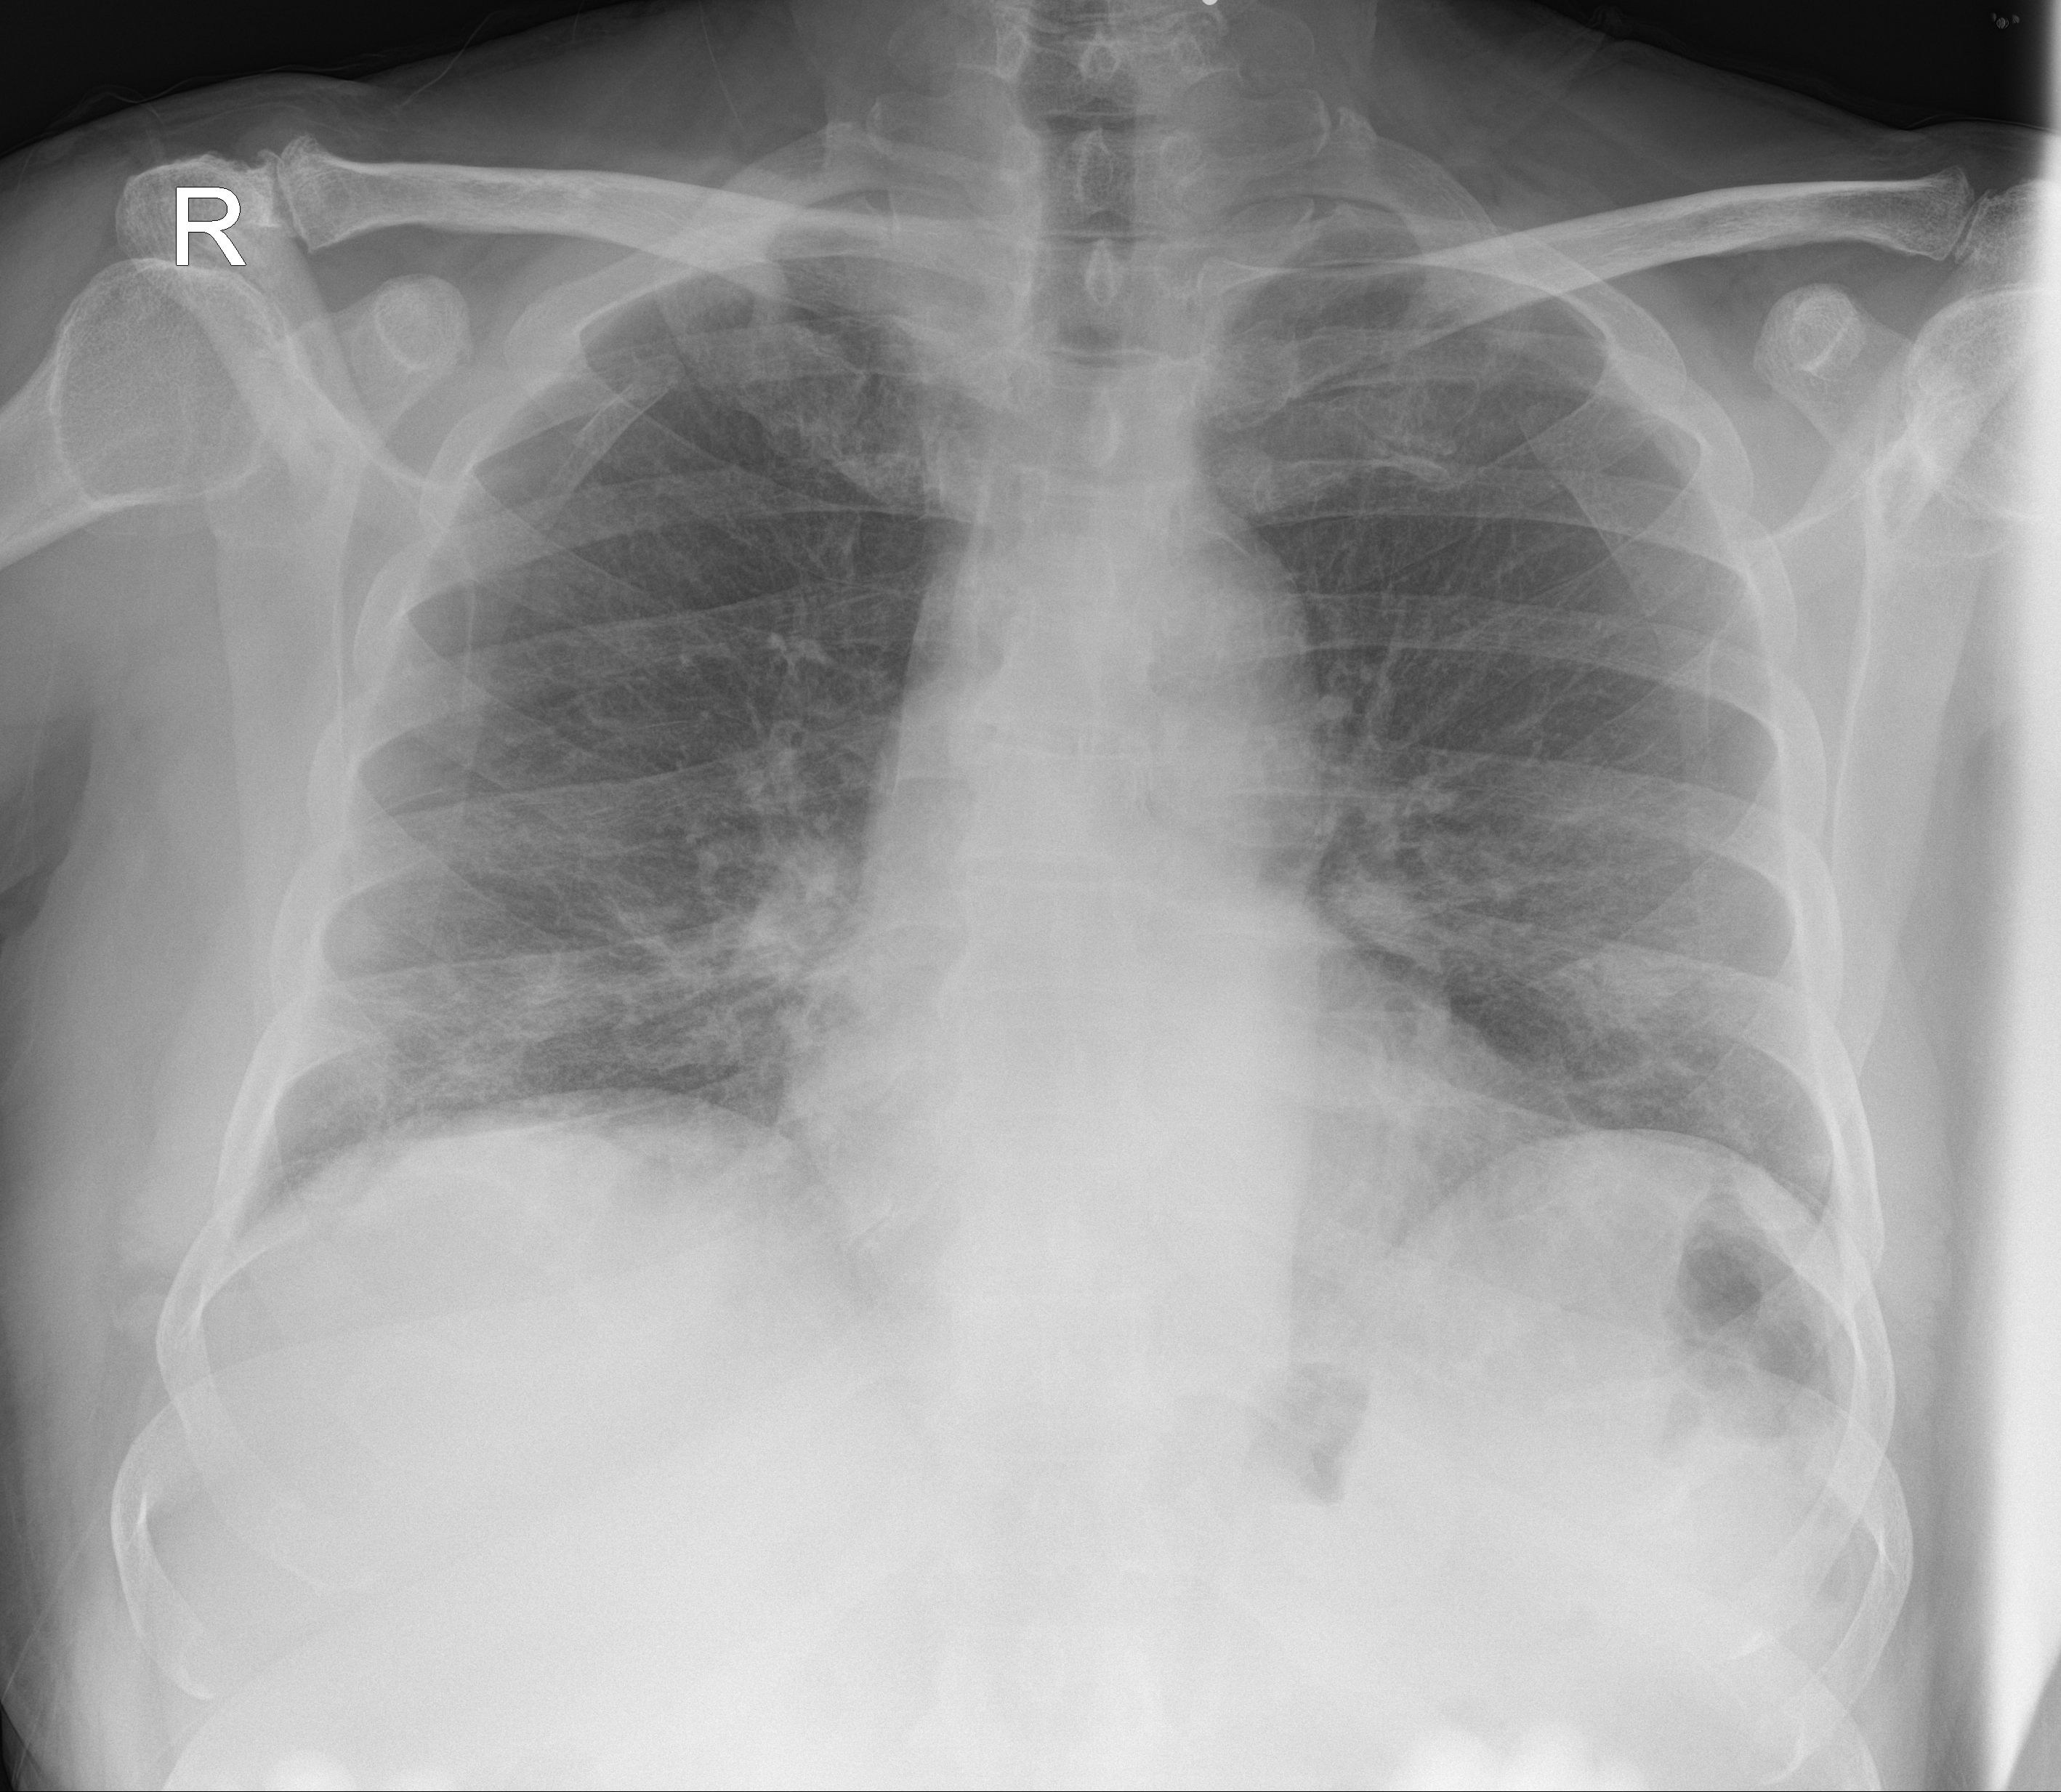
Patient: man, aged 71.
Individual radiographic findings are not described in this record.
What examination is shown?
Chest X-ray.
A nasopharyngeal swab confirmed SARS-CoV-2 infection in this patient.